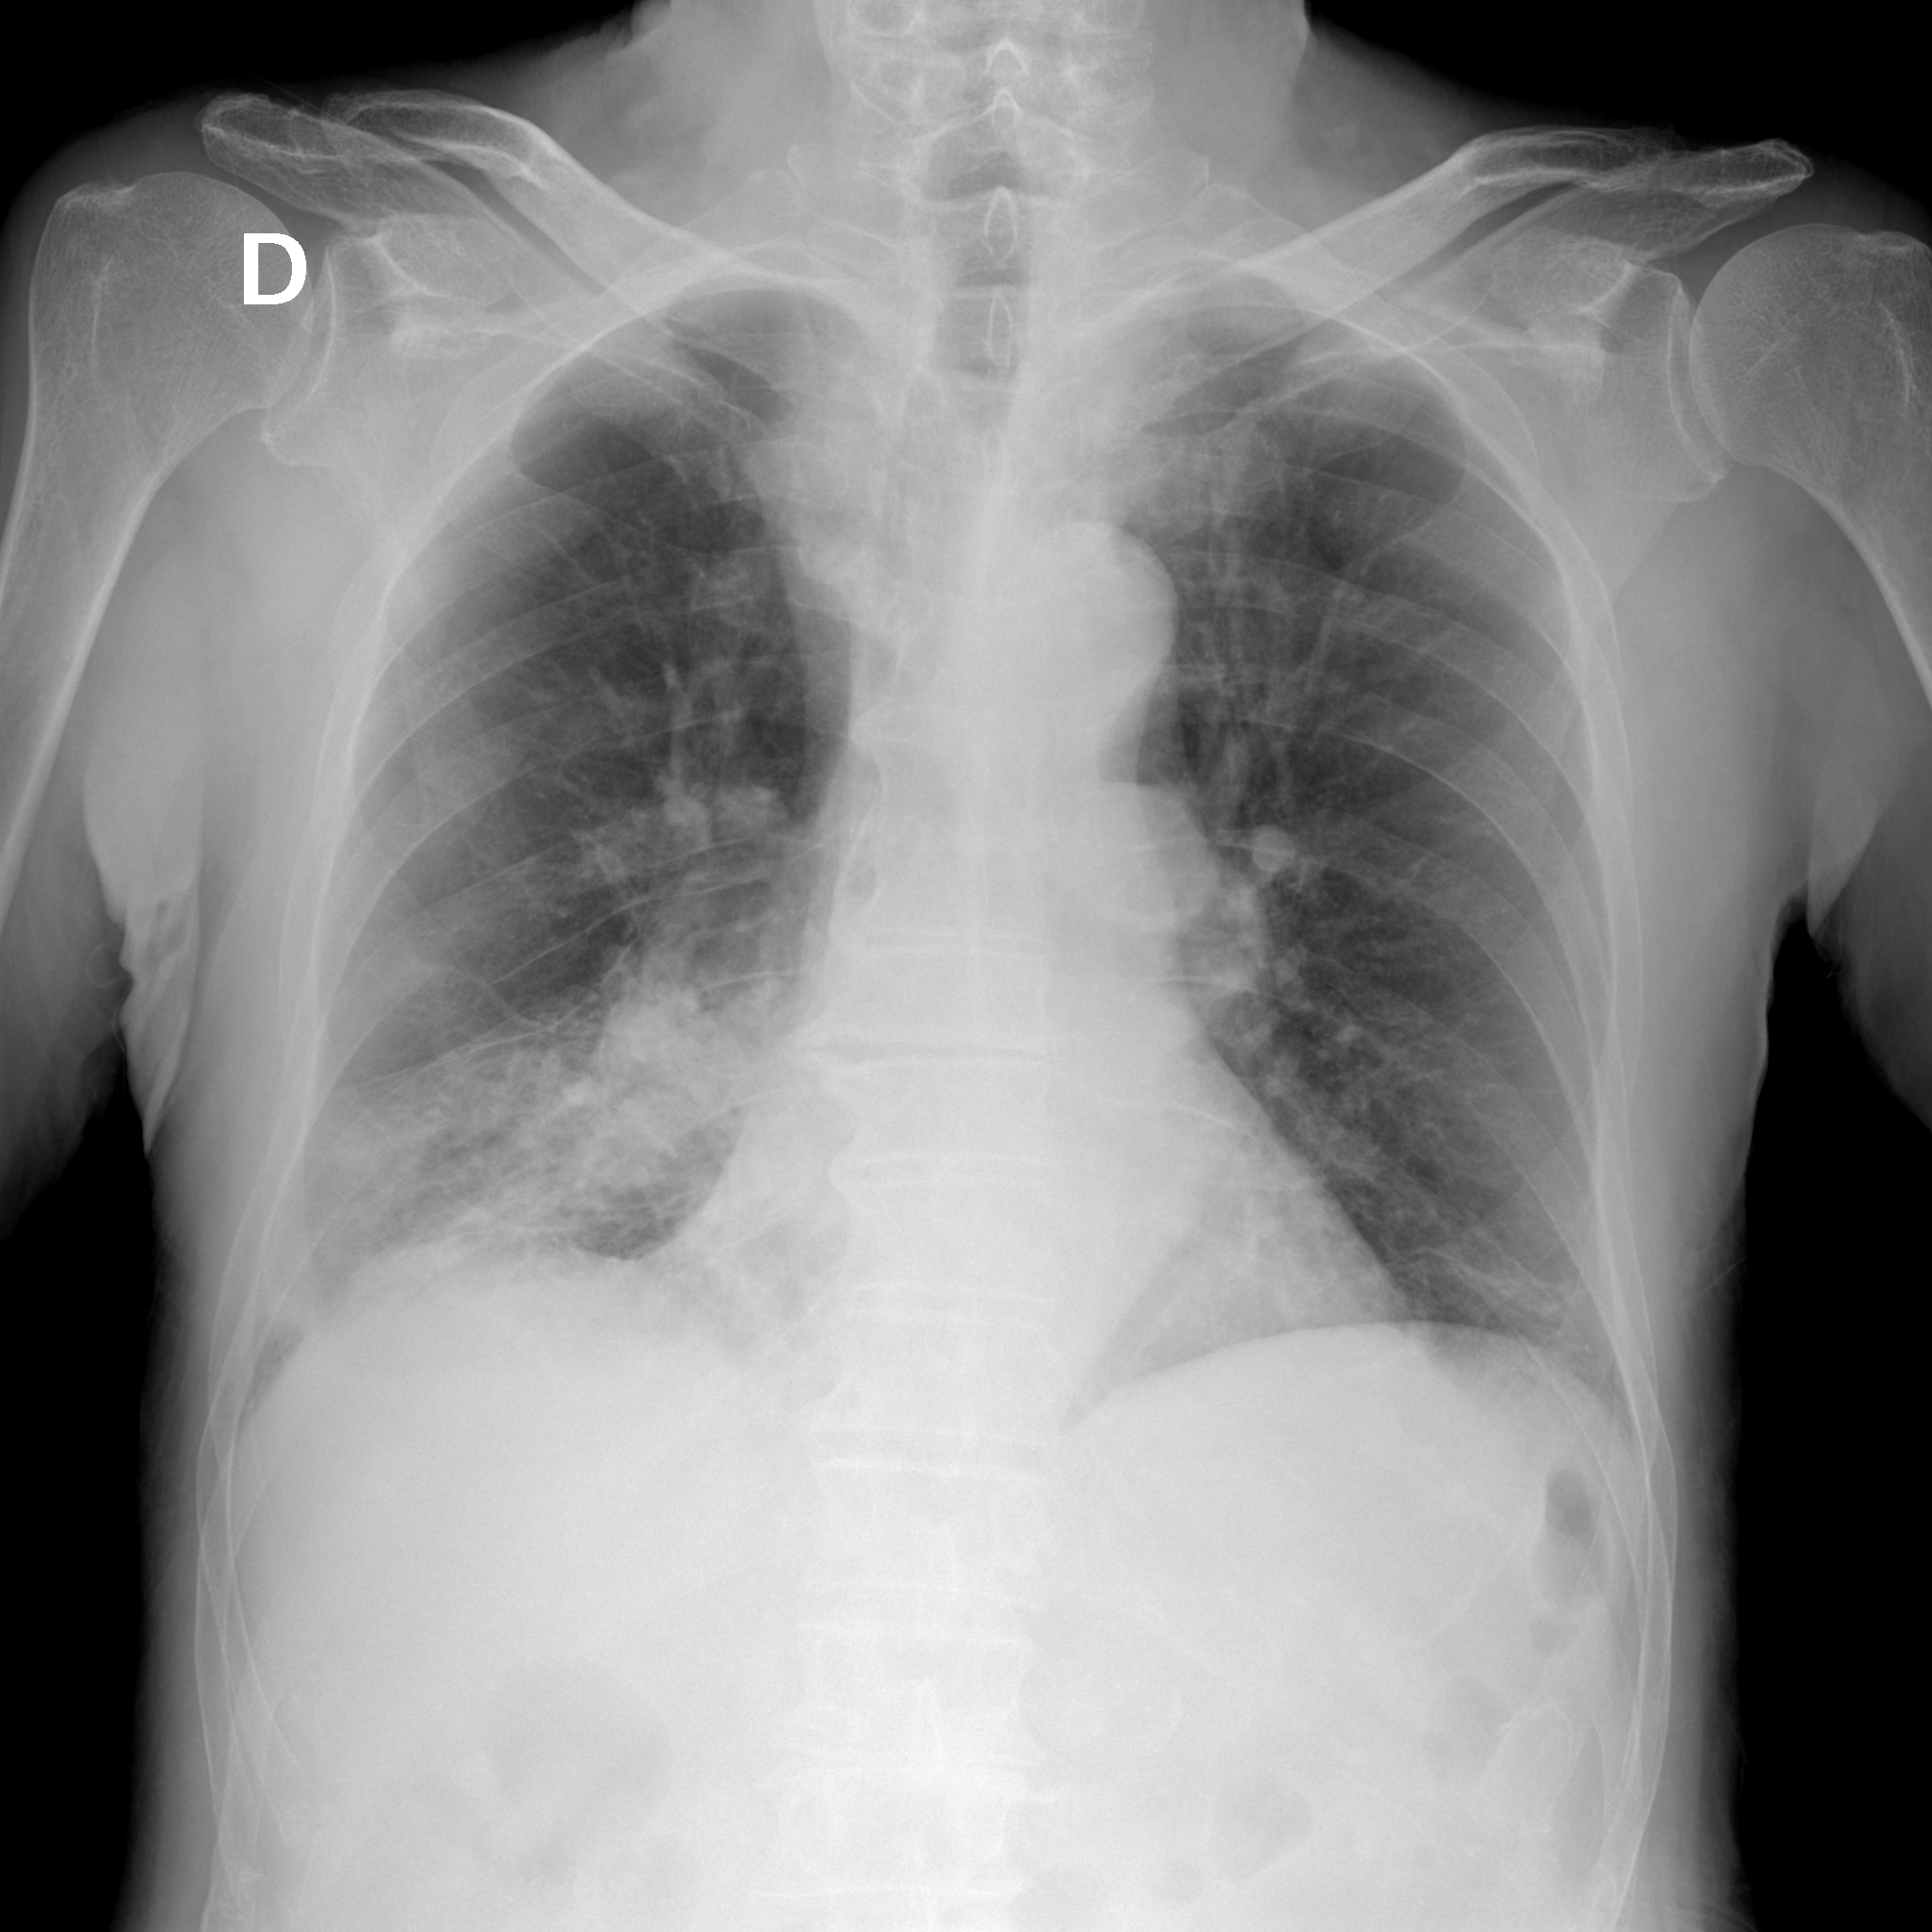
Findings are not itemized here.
Radiograph of the thorax, anteroposterior (AP) projection.
The patient's COVID-19 swab test came back positive.